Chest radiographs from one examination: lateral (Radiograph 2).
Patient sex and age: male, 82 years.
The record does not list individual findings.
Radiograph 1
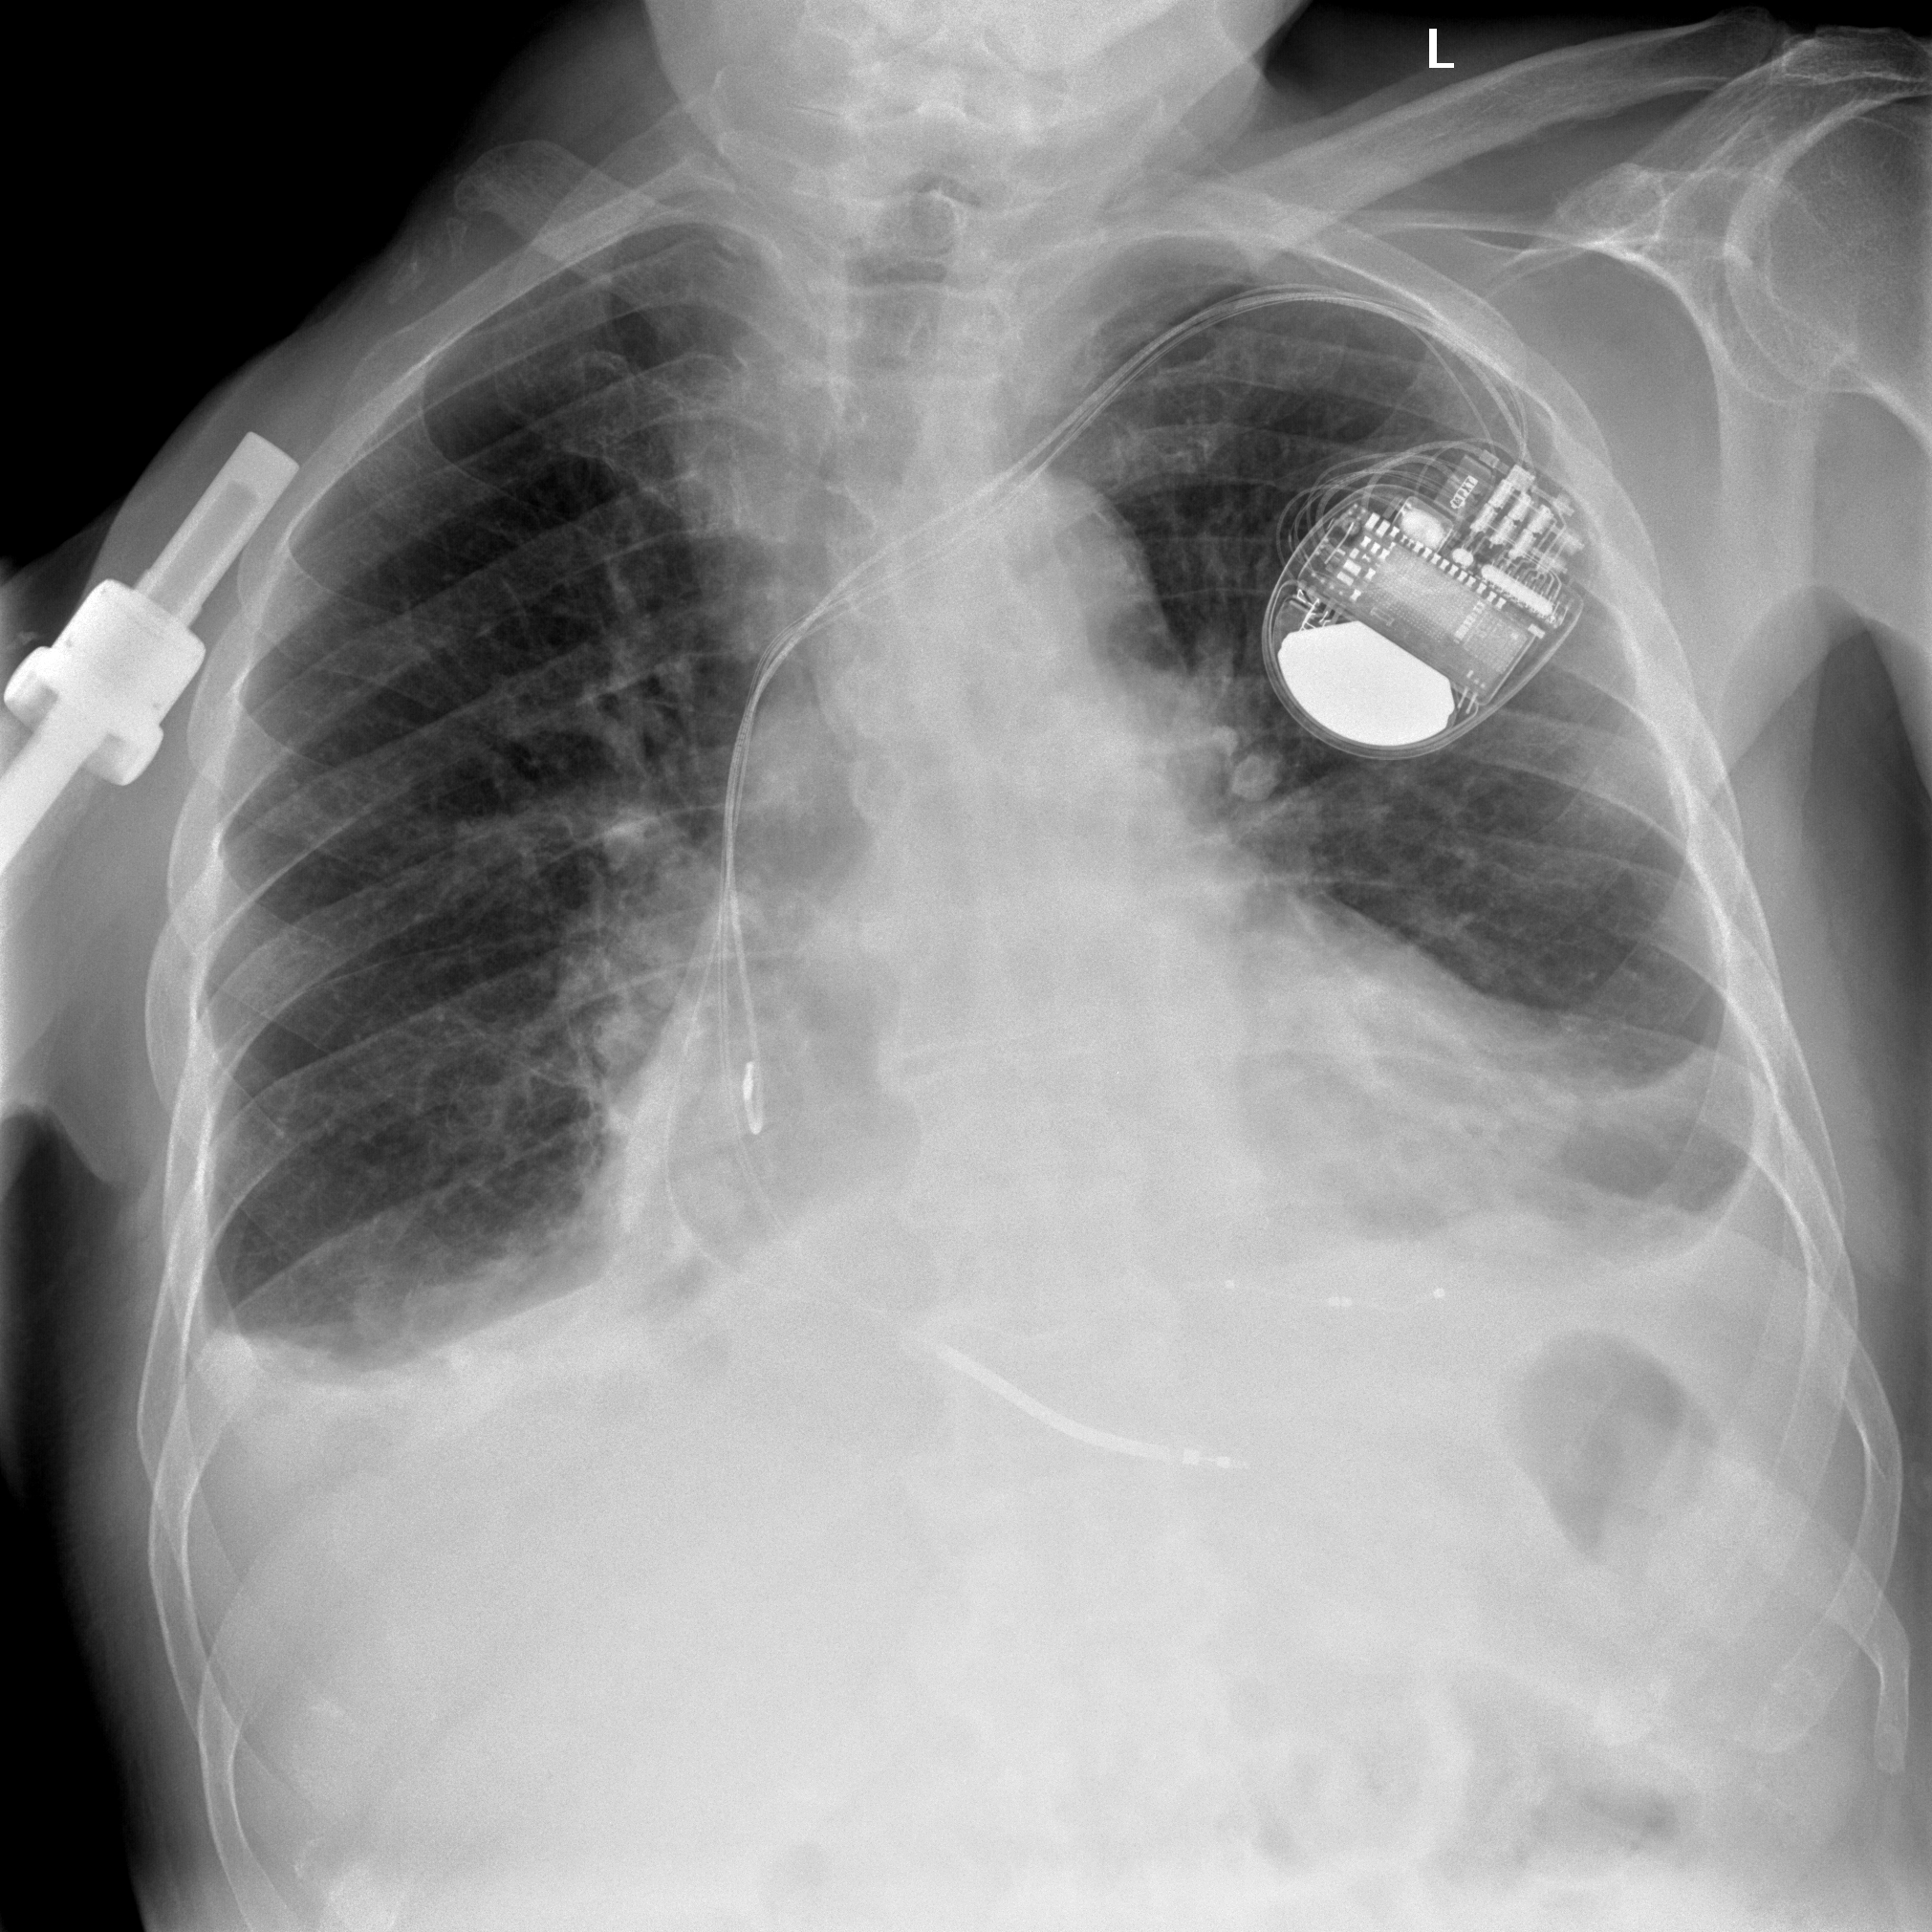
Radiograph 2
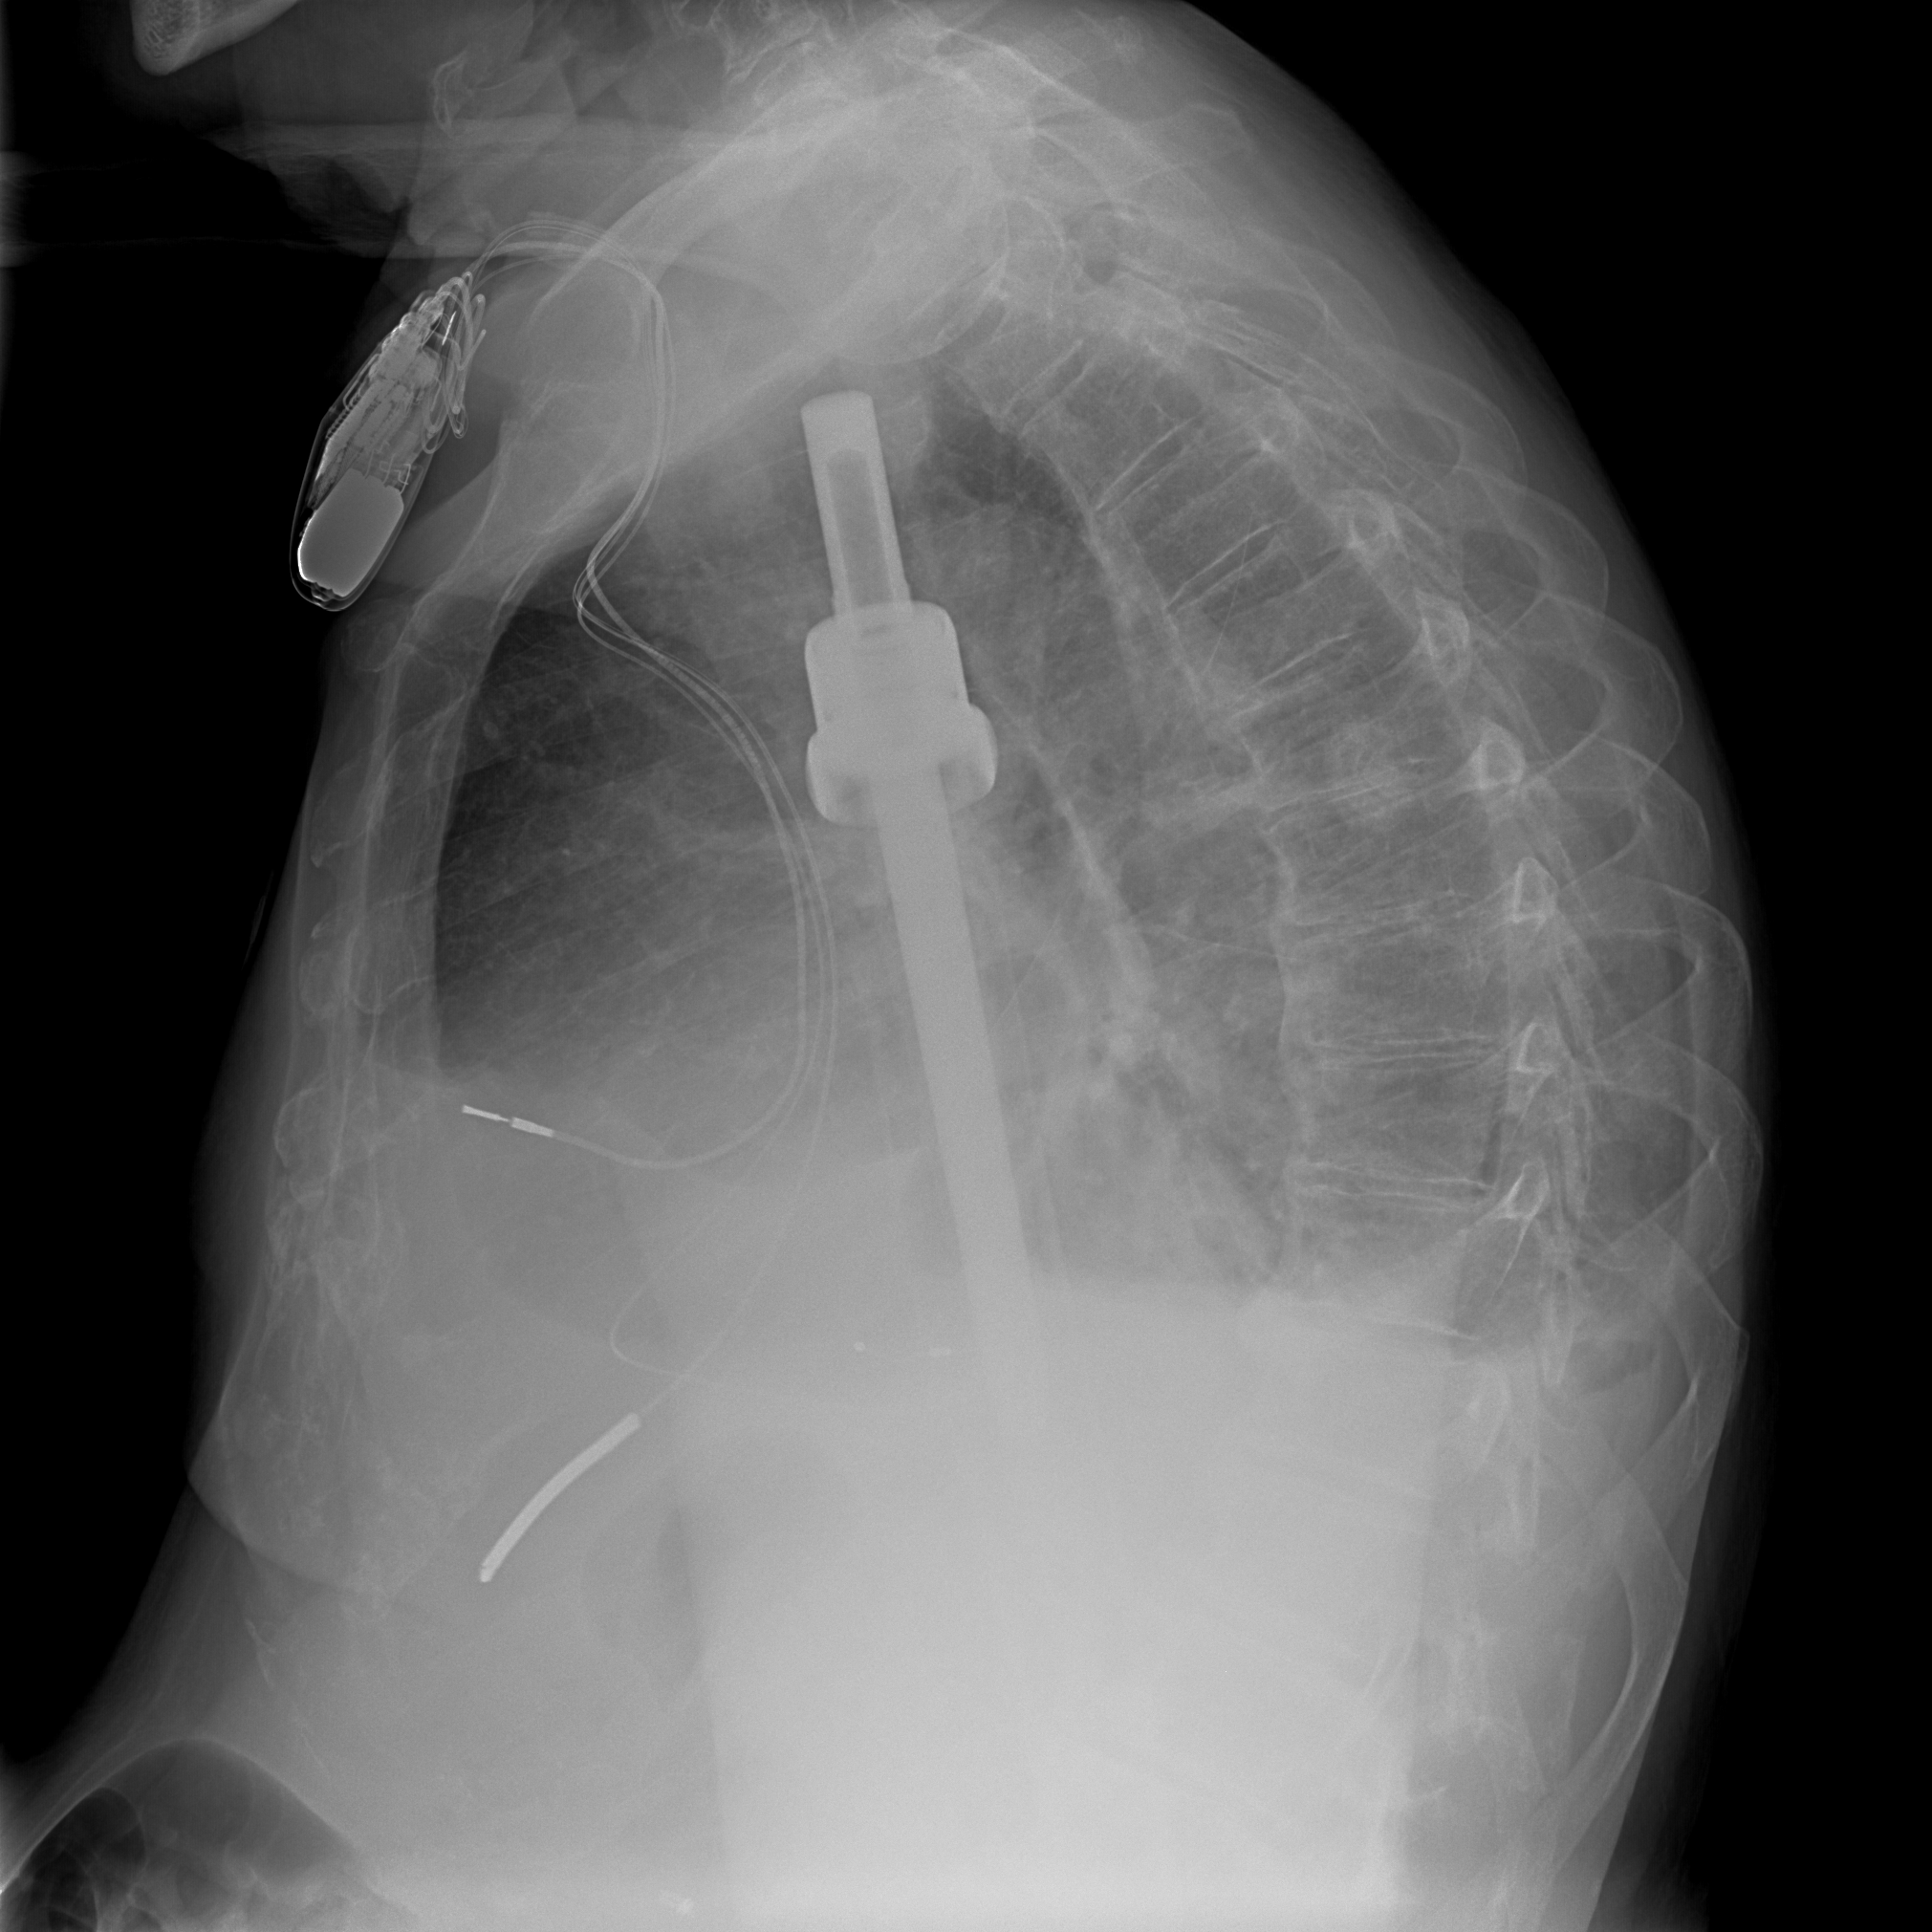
The patient tested positive for COVID-19 on a nasopharyngeal swab.
An abnormal finding was recorded.